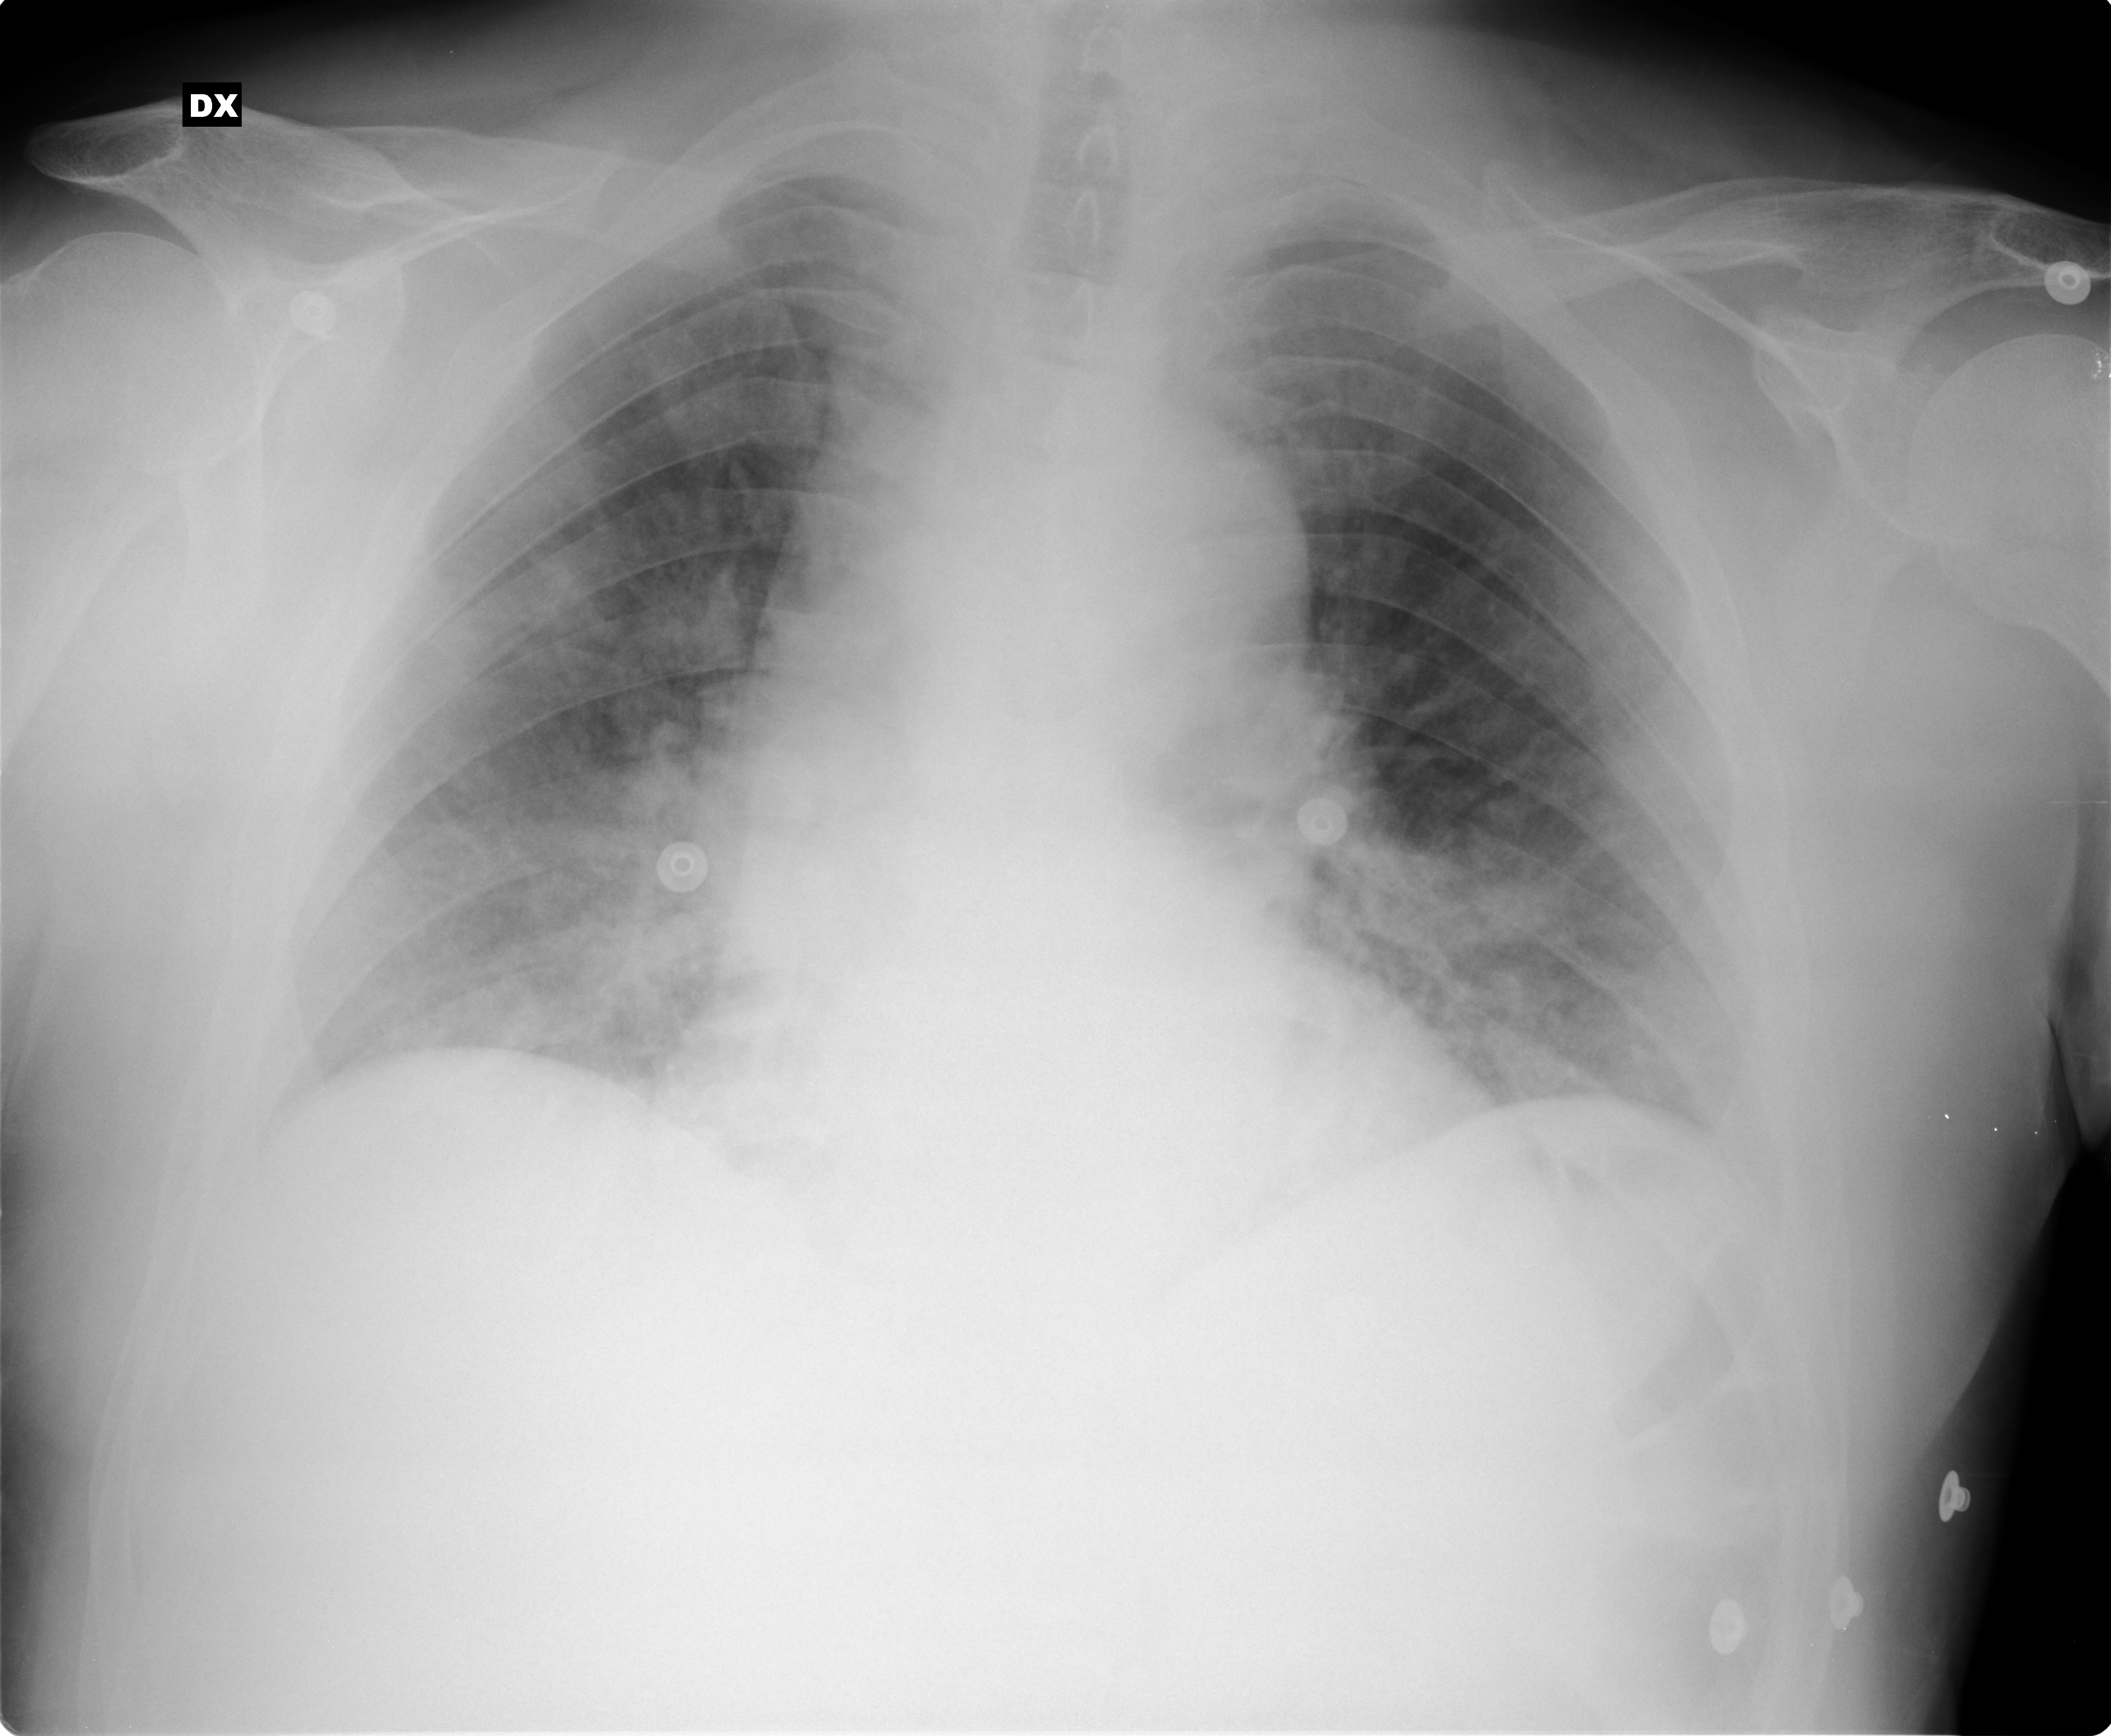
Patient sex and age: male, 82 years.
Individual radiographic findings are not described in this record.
Chest X-ray.
LABORATORY (SARS-CoV-2, nasopharyngeal swab):
Positive (virus detected).
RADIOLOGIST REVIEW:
Radiological finding recorded.